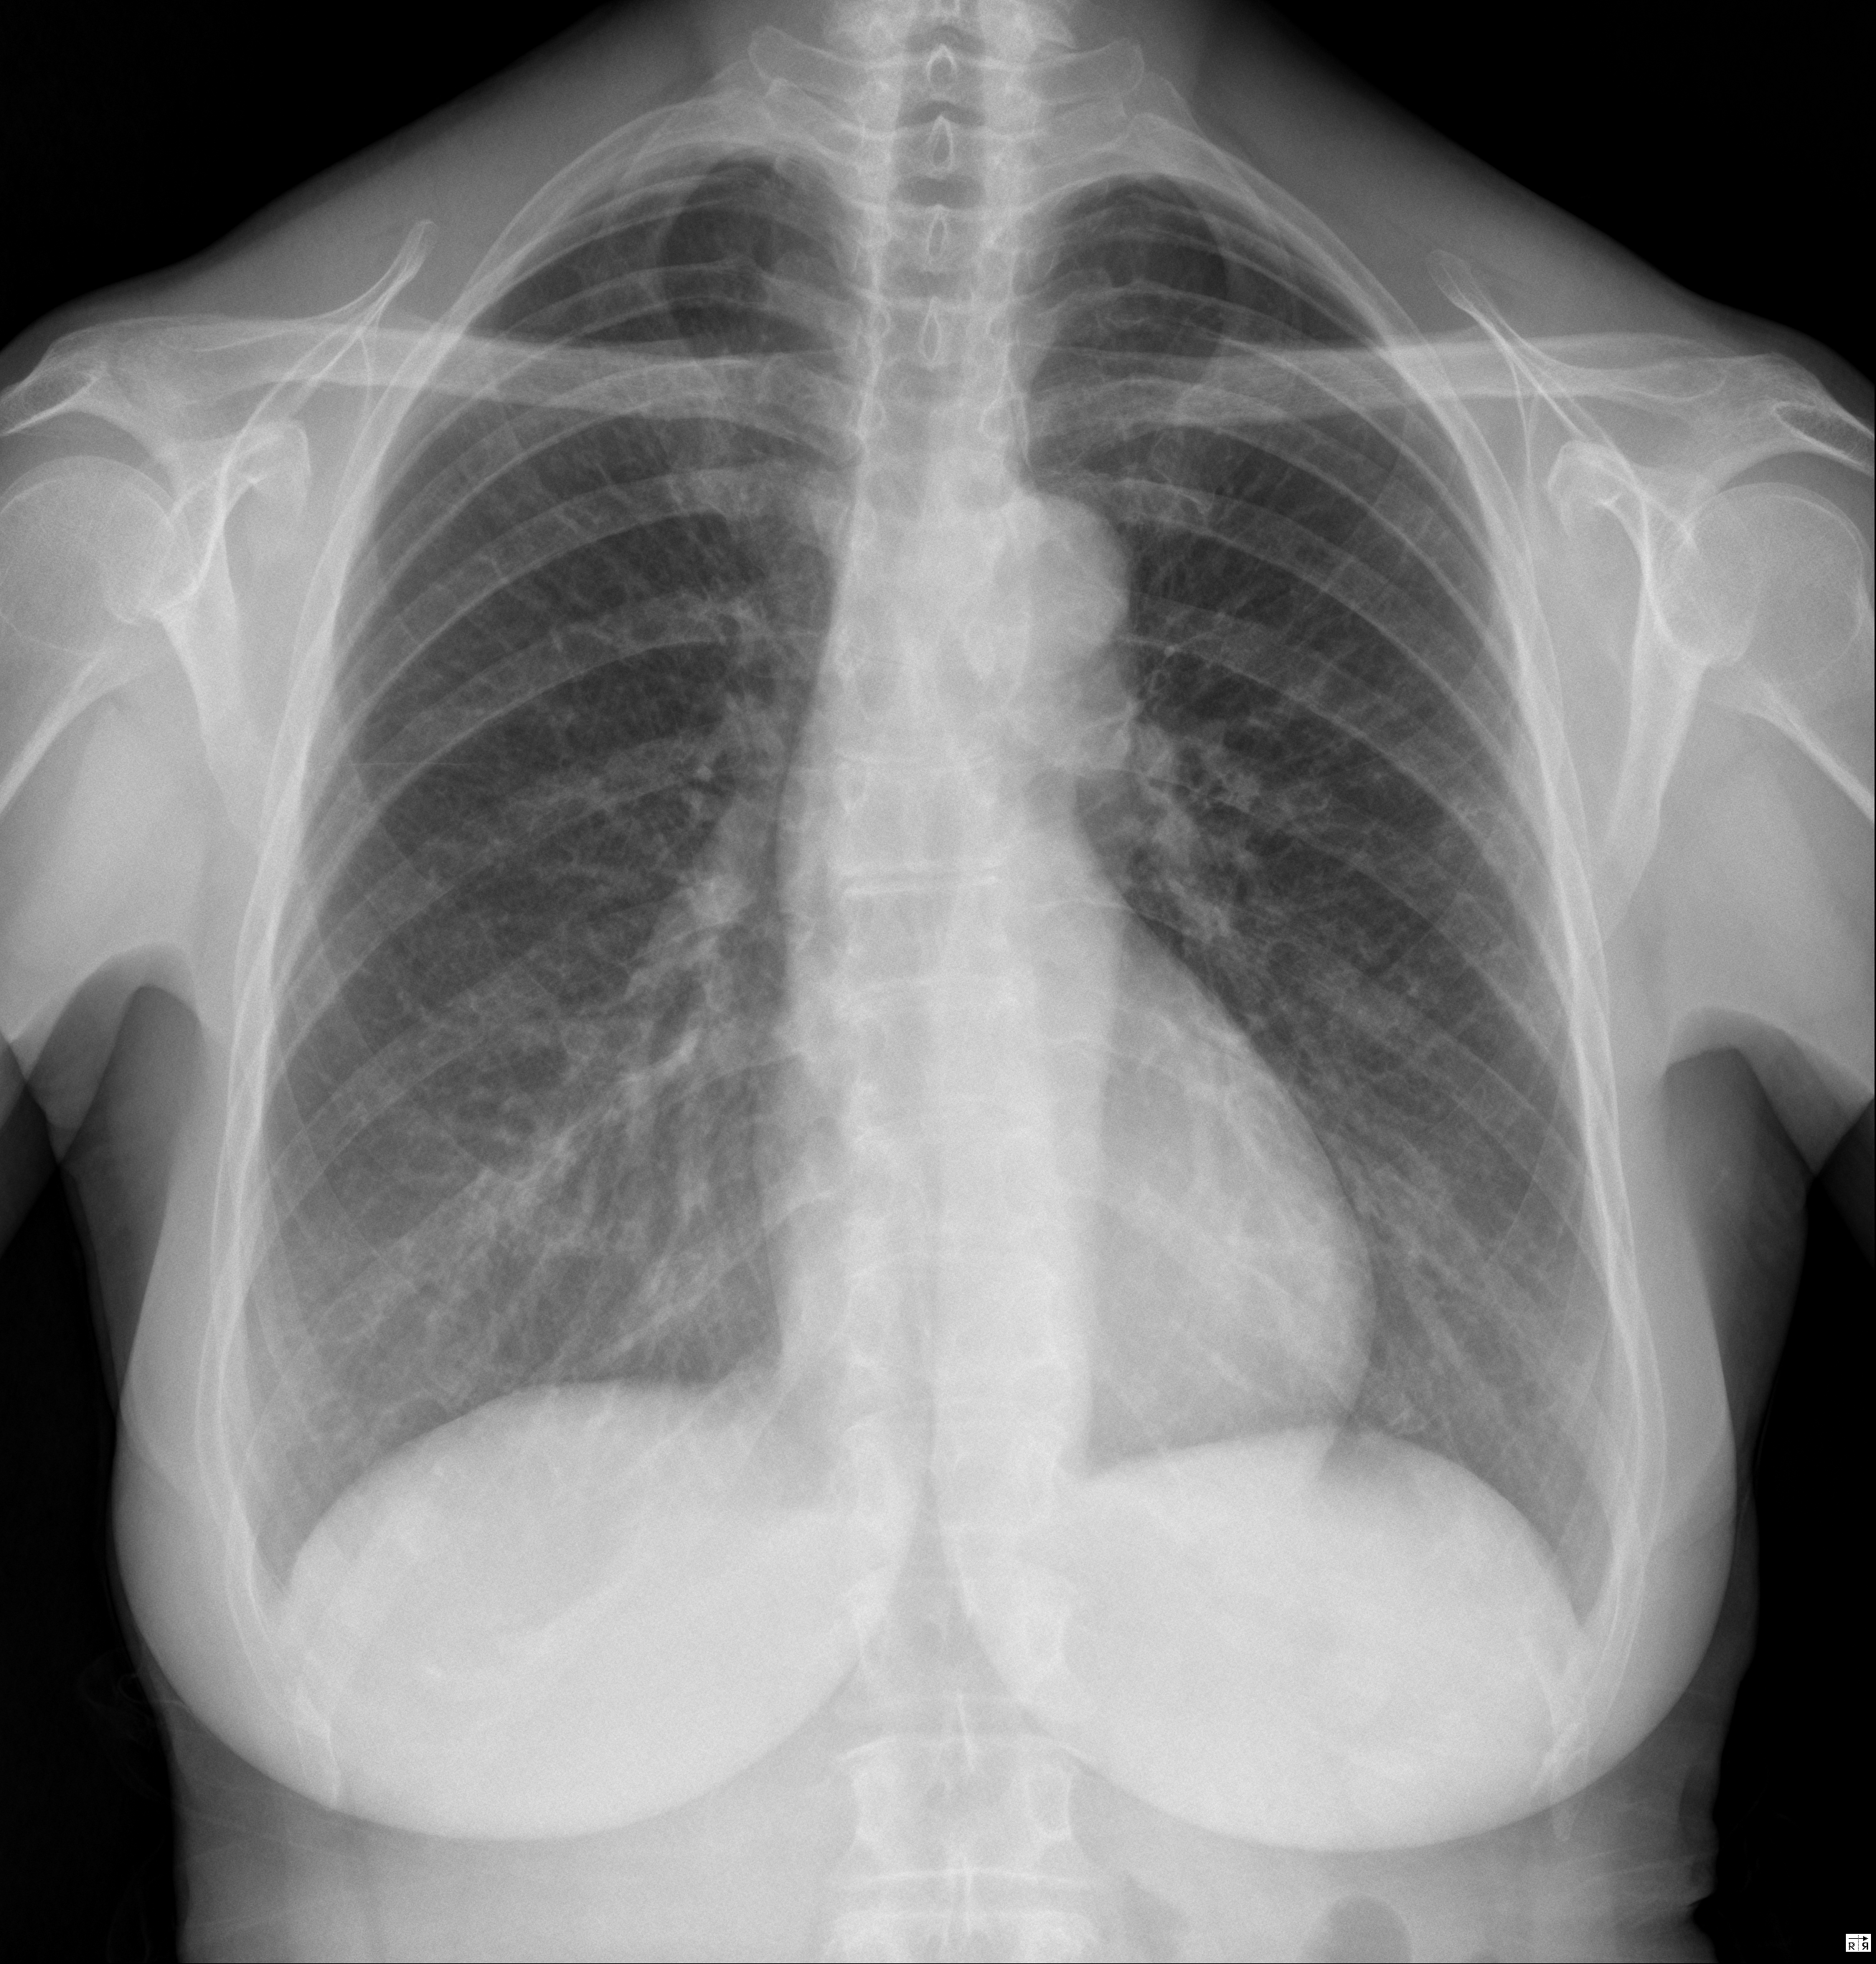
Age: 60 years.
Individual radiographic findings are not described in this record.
{
  "study": "CXR",
  "view": "PA (posteroanterior)",
  "patient_sex": "female",
  "sars_cov_2_swab": "positive"
}